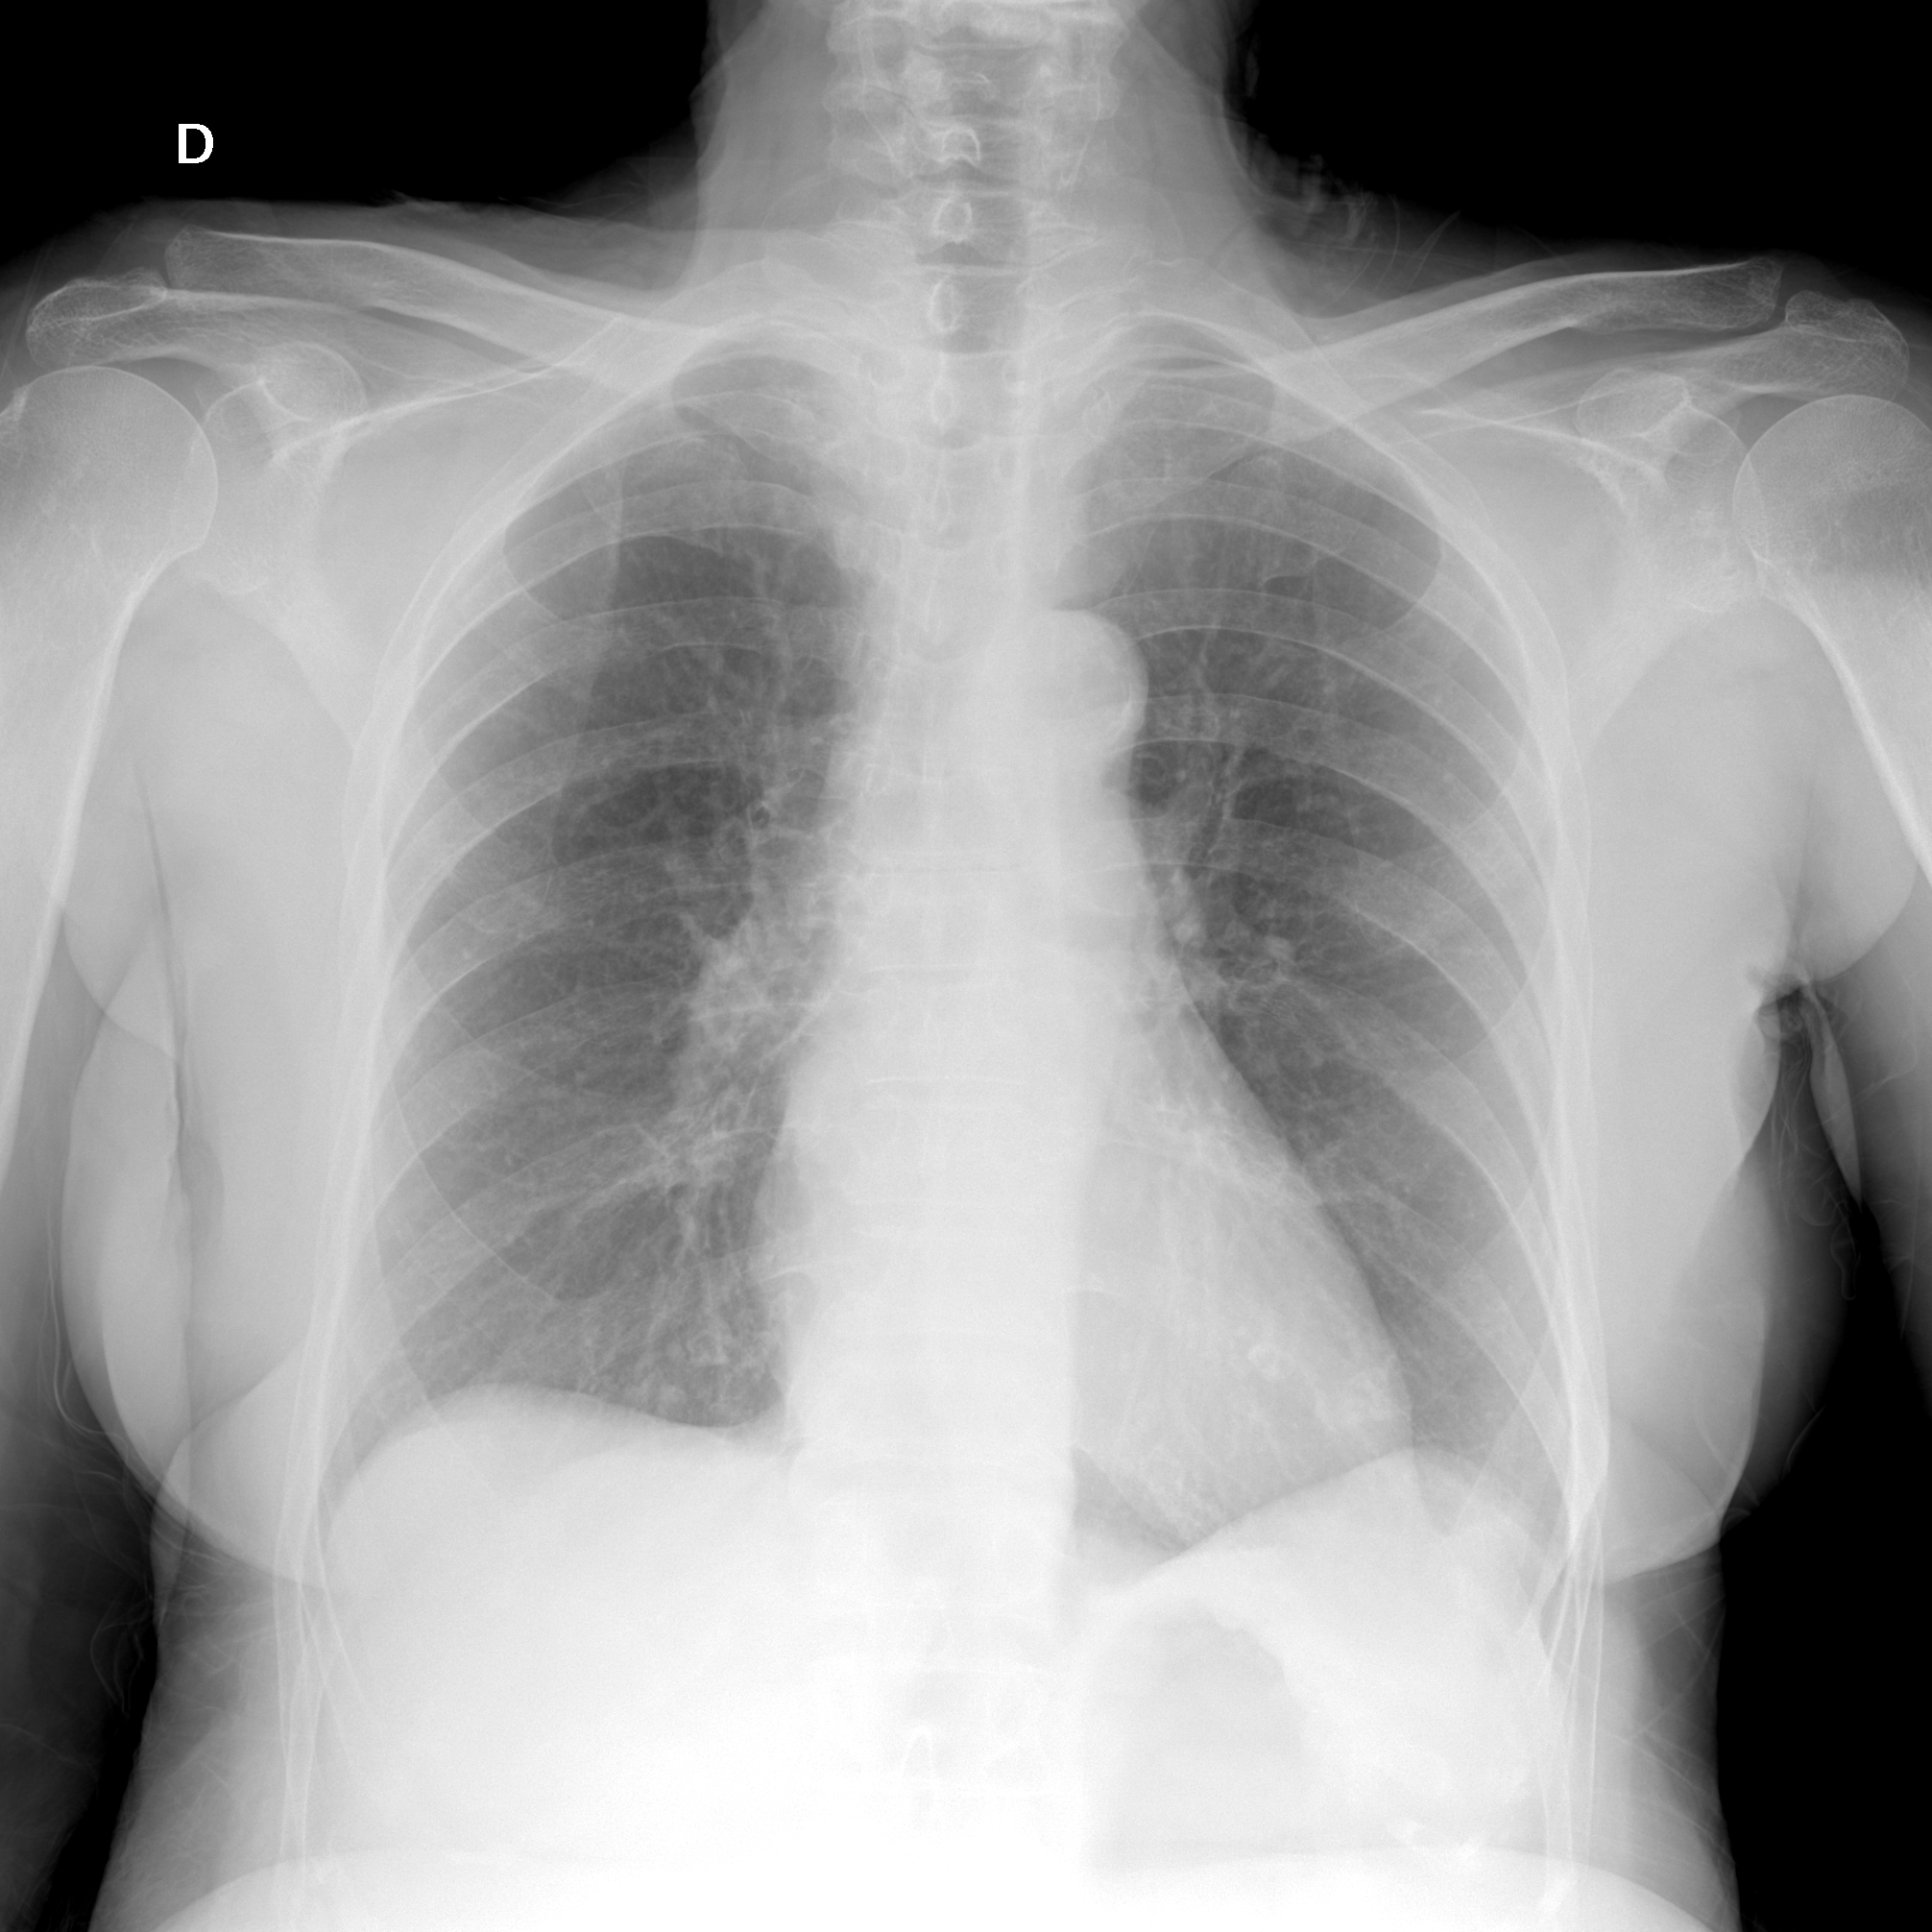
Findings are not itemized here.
{"study": "chest X-ray", "sars_cov_2_swab": "negative (virus not detected)", "finding_label": "no apparent lung abnormality"}